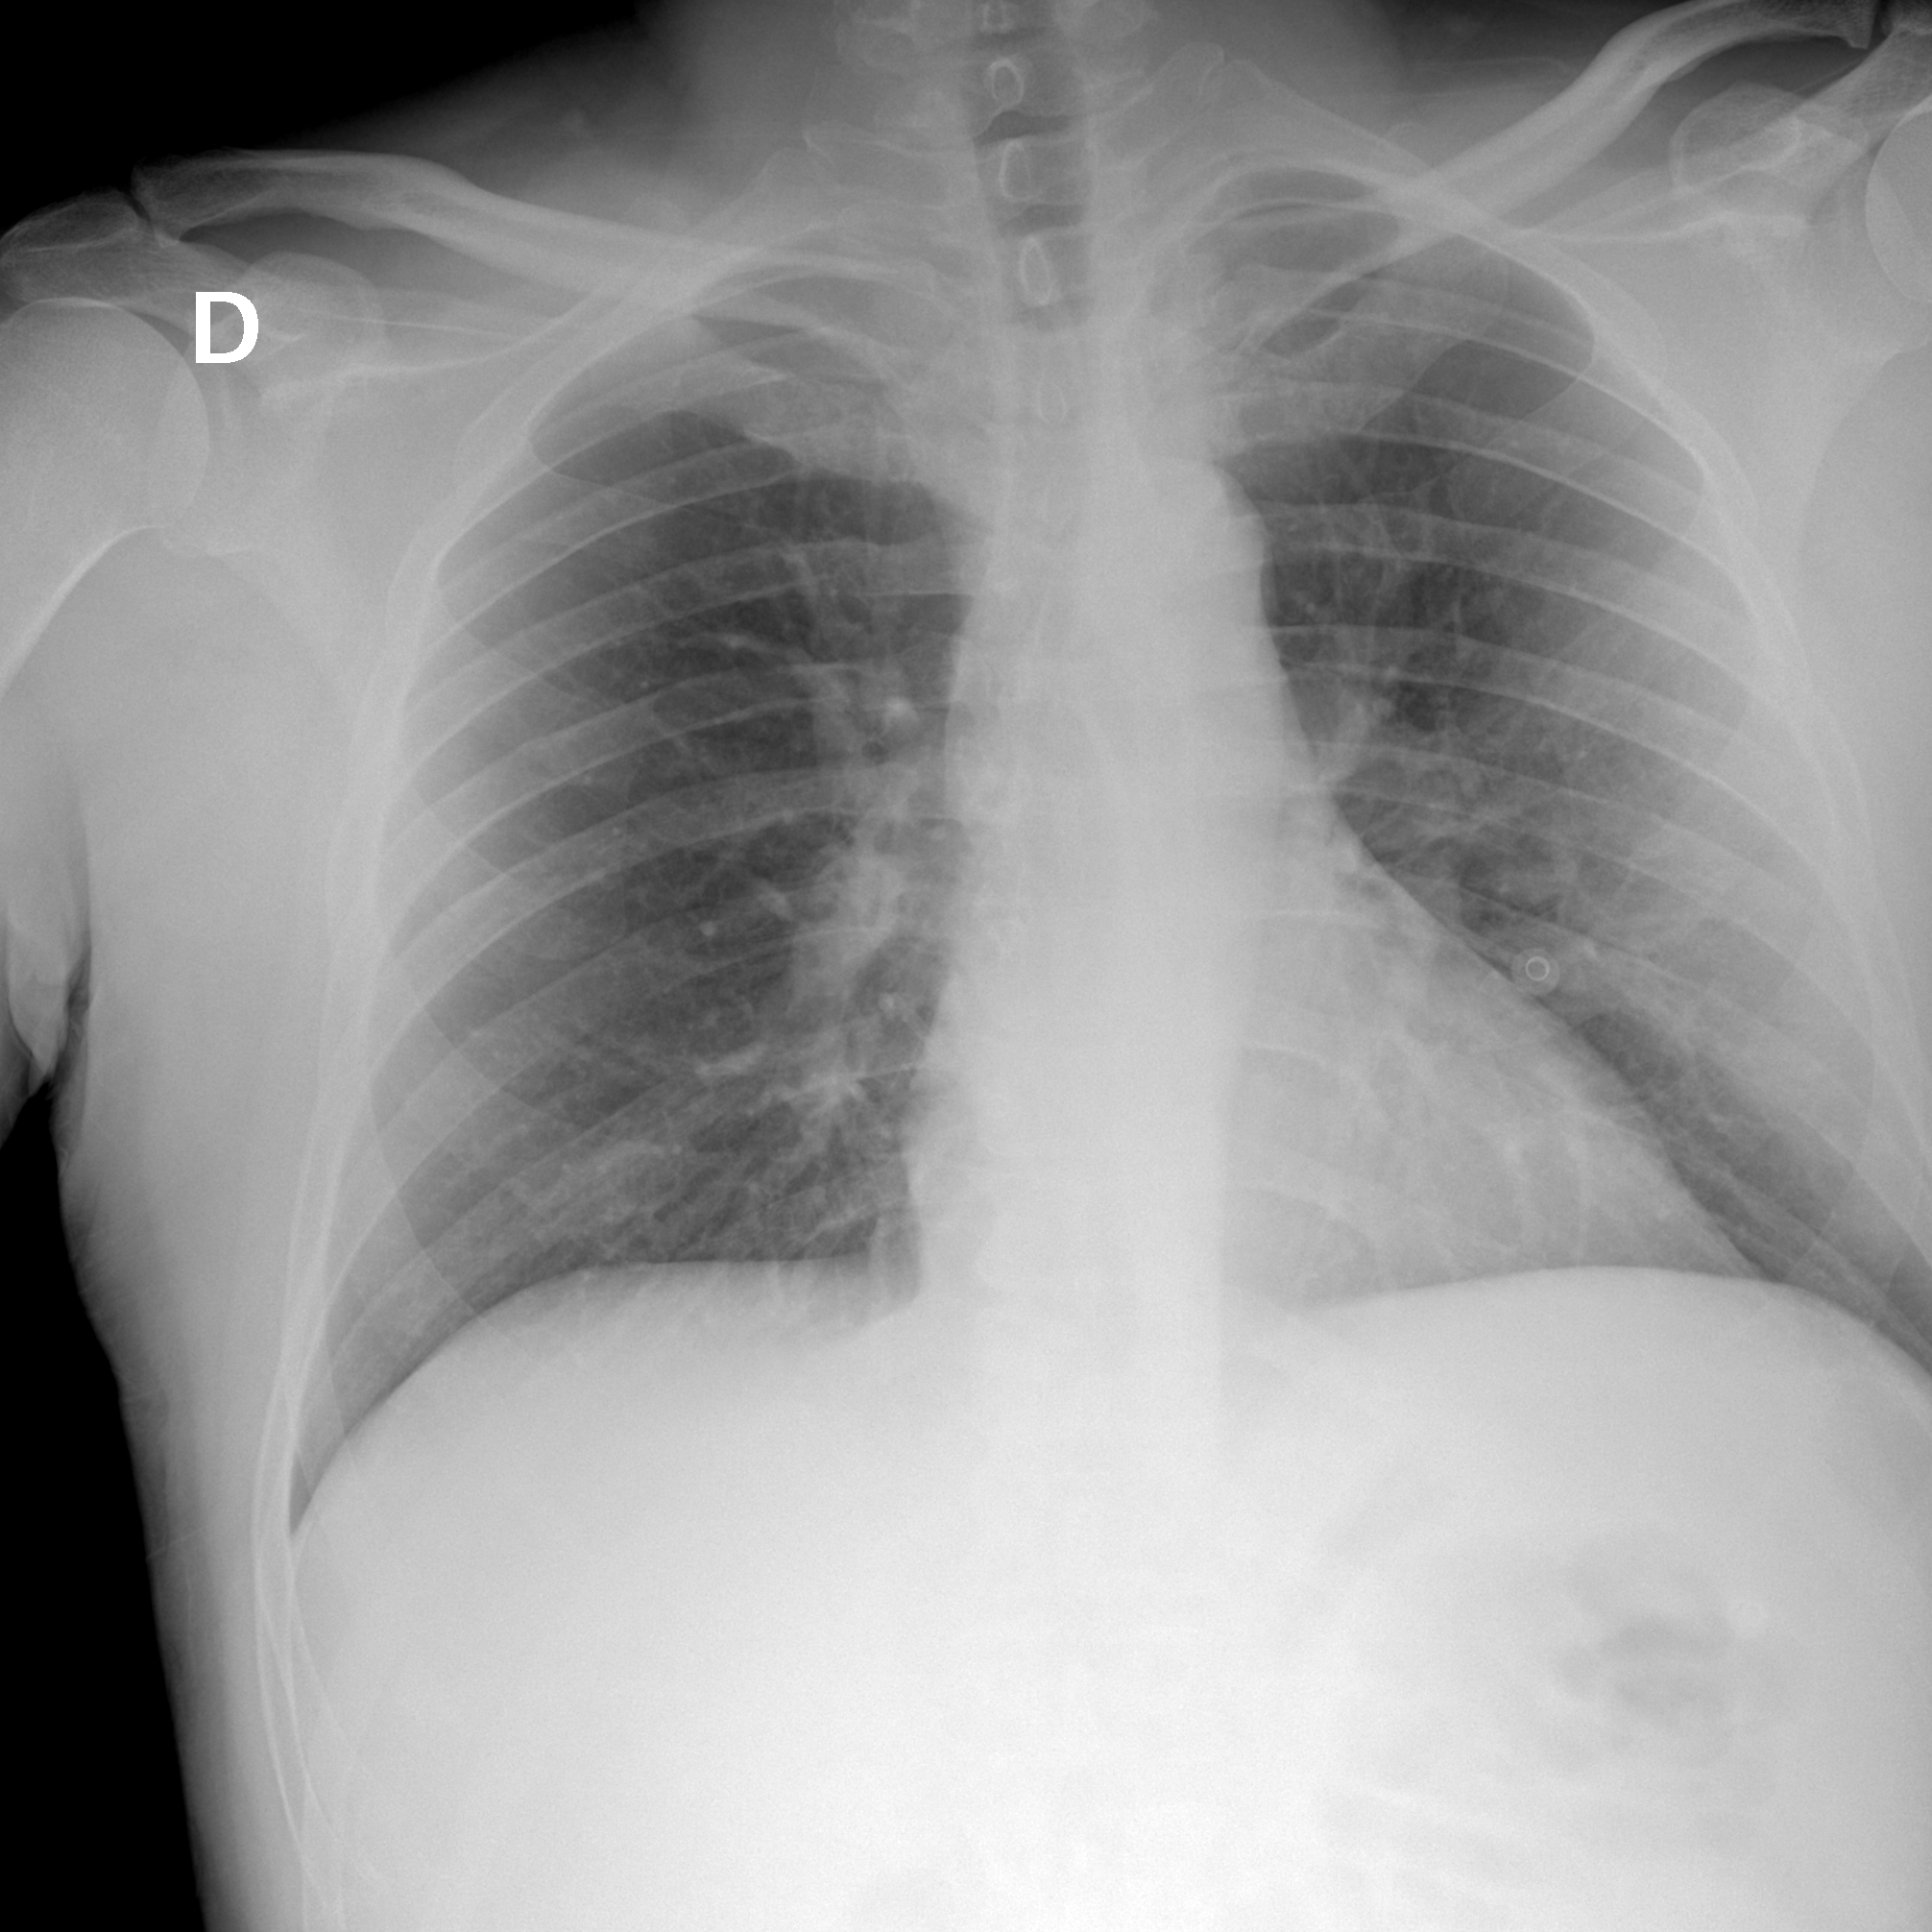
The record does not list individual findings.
{
  "study": "chest radiograph",
  "view": "AP (anteroposterior)",
  "sars_cov_2_swab": "positive"
}